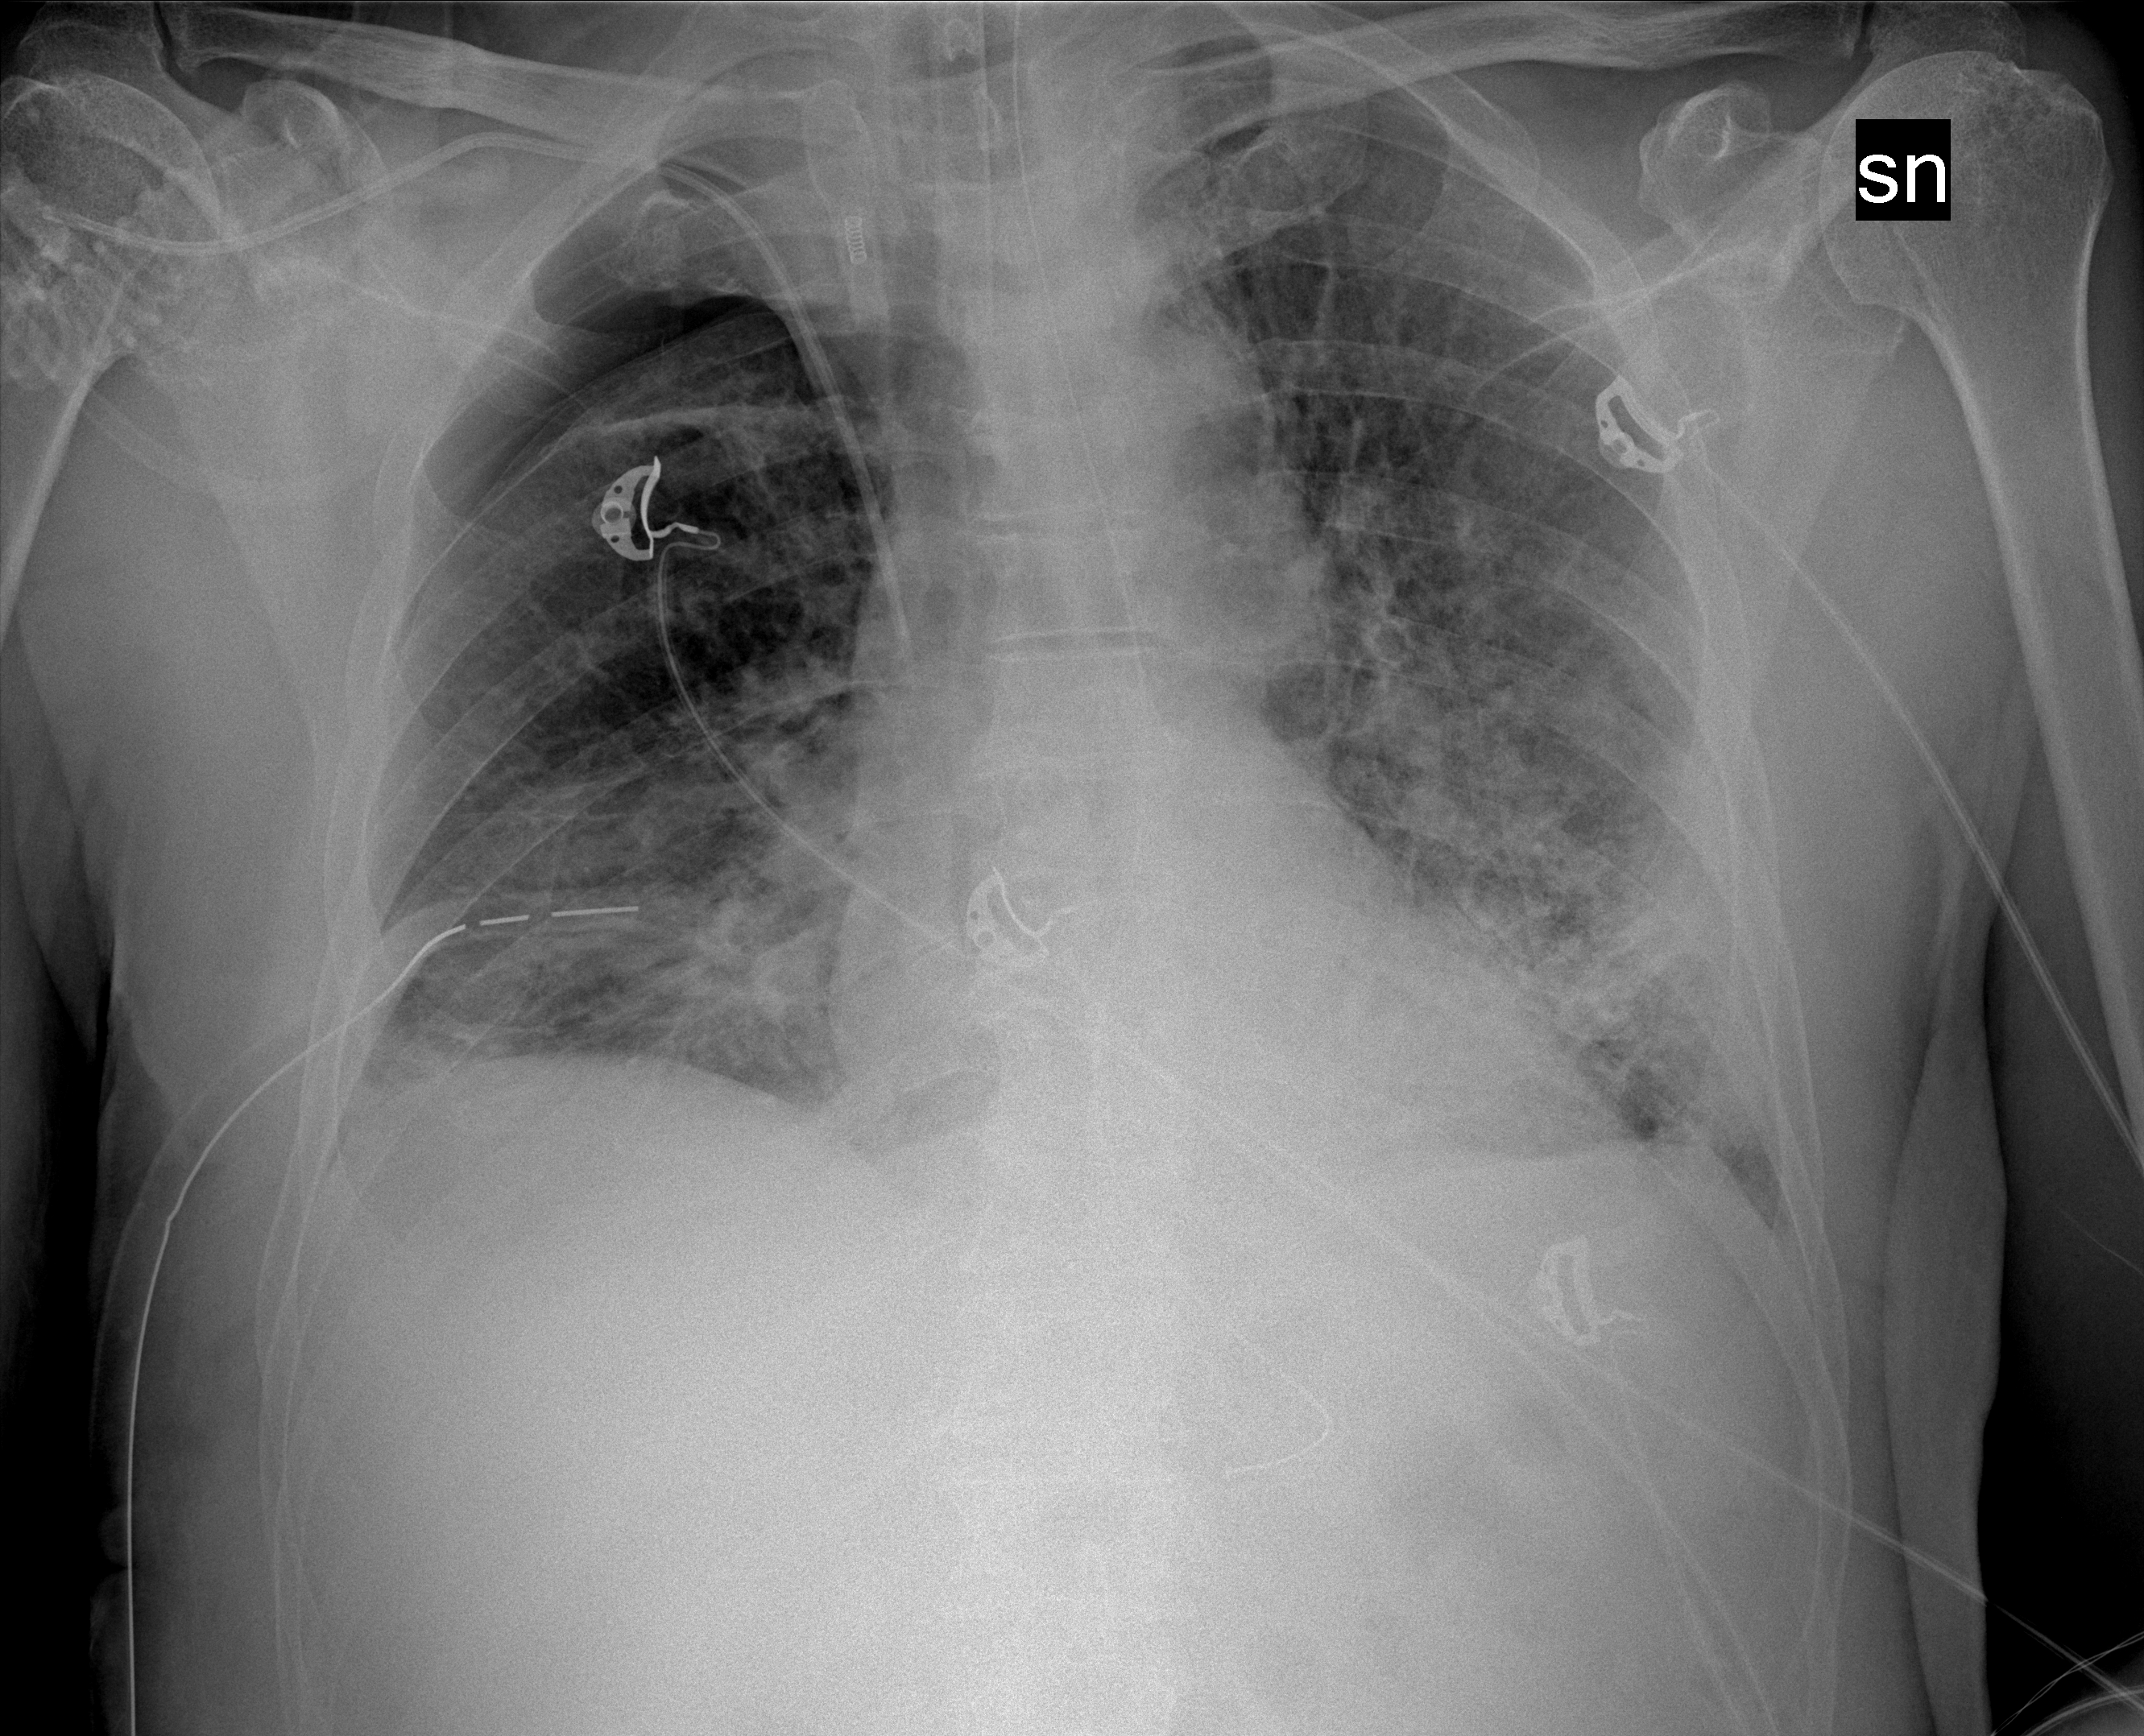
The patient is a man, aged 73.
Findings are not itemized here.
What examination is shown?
Chest X-ray.
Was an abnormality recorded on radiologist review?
Yes. A radiological abnormality was recorded on review by radiologists.
Laboratory testing of a nasopharyngeal swab was positive for SARS-CoV-2.